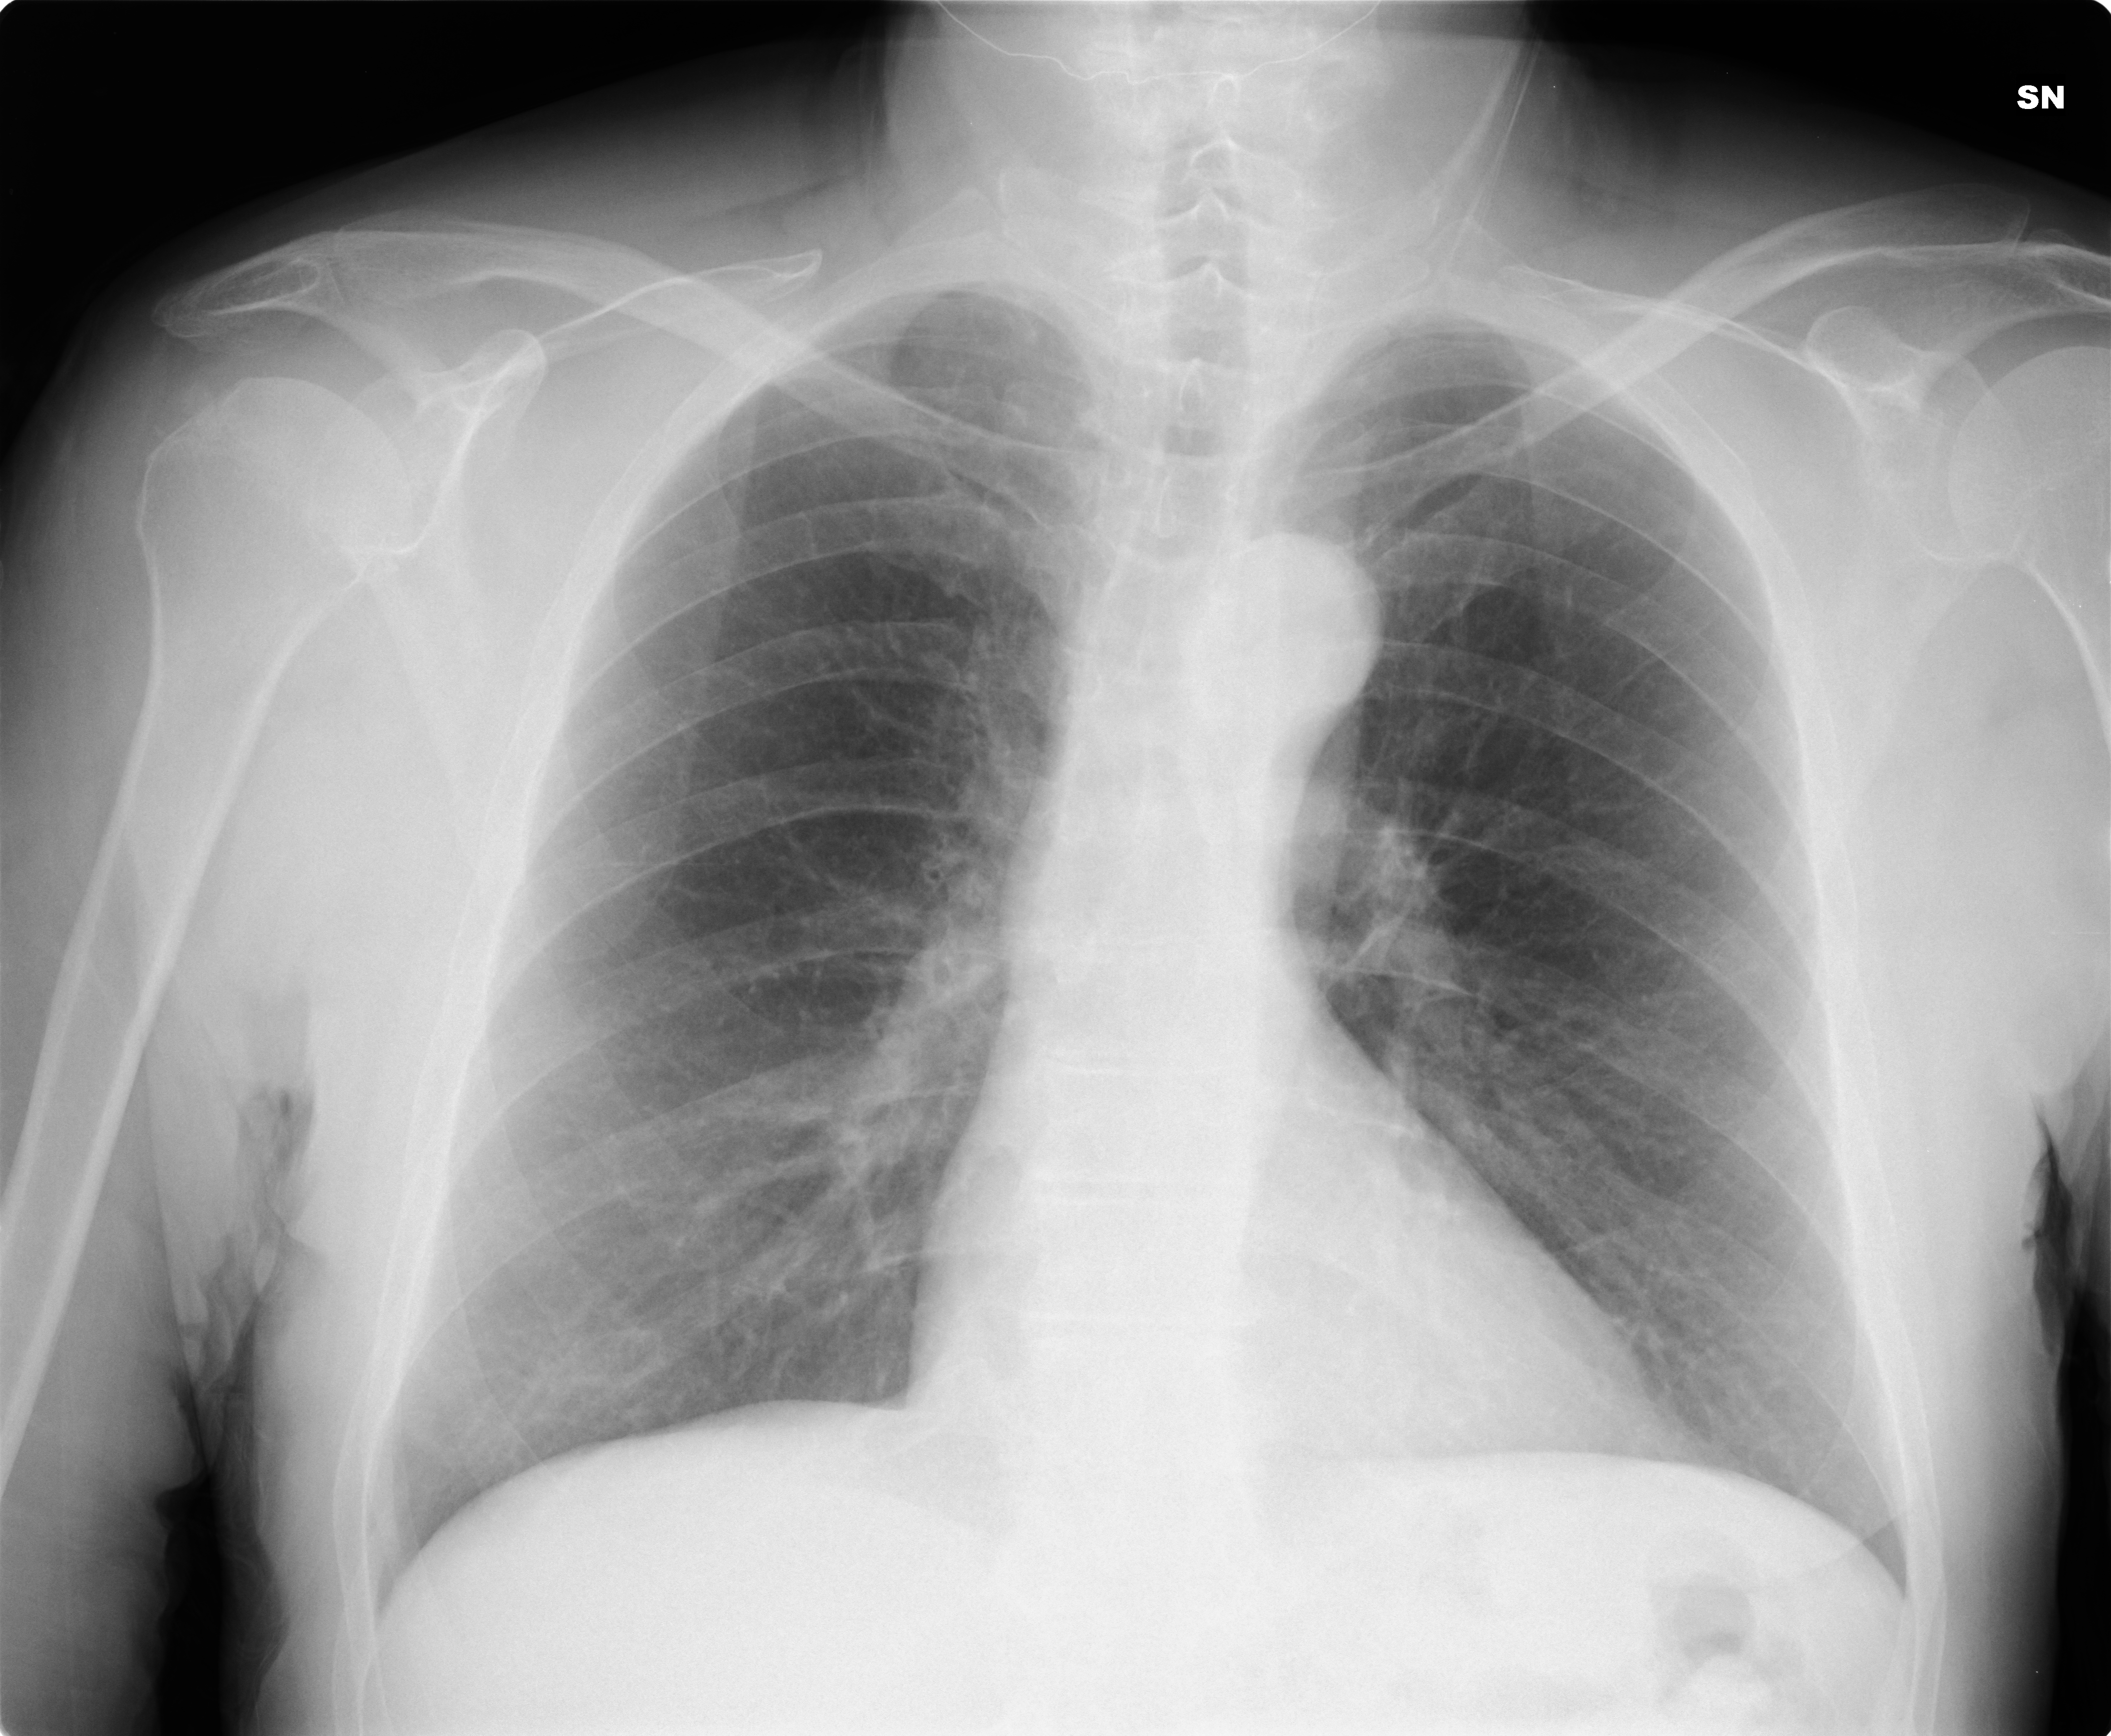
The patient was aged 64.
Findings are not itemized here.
{
  "study": "chest radiograph",
  "patient_sex": "male",
  "sars_cov_2_swab": "positive",
  "radiologist_label": "no apparent lung abnormality"
}